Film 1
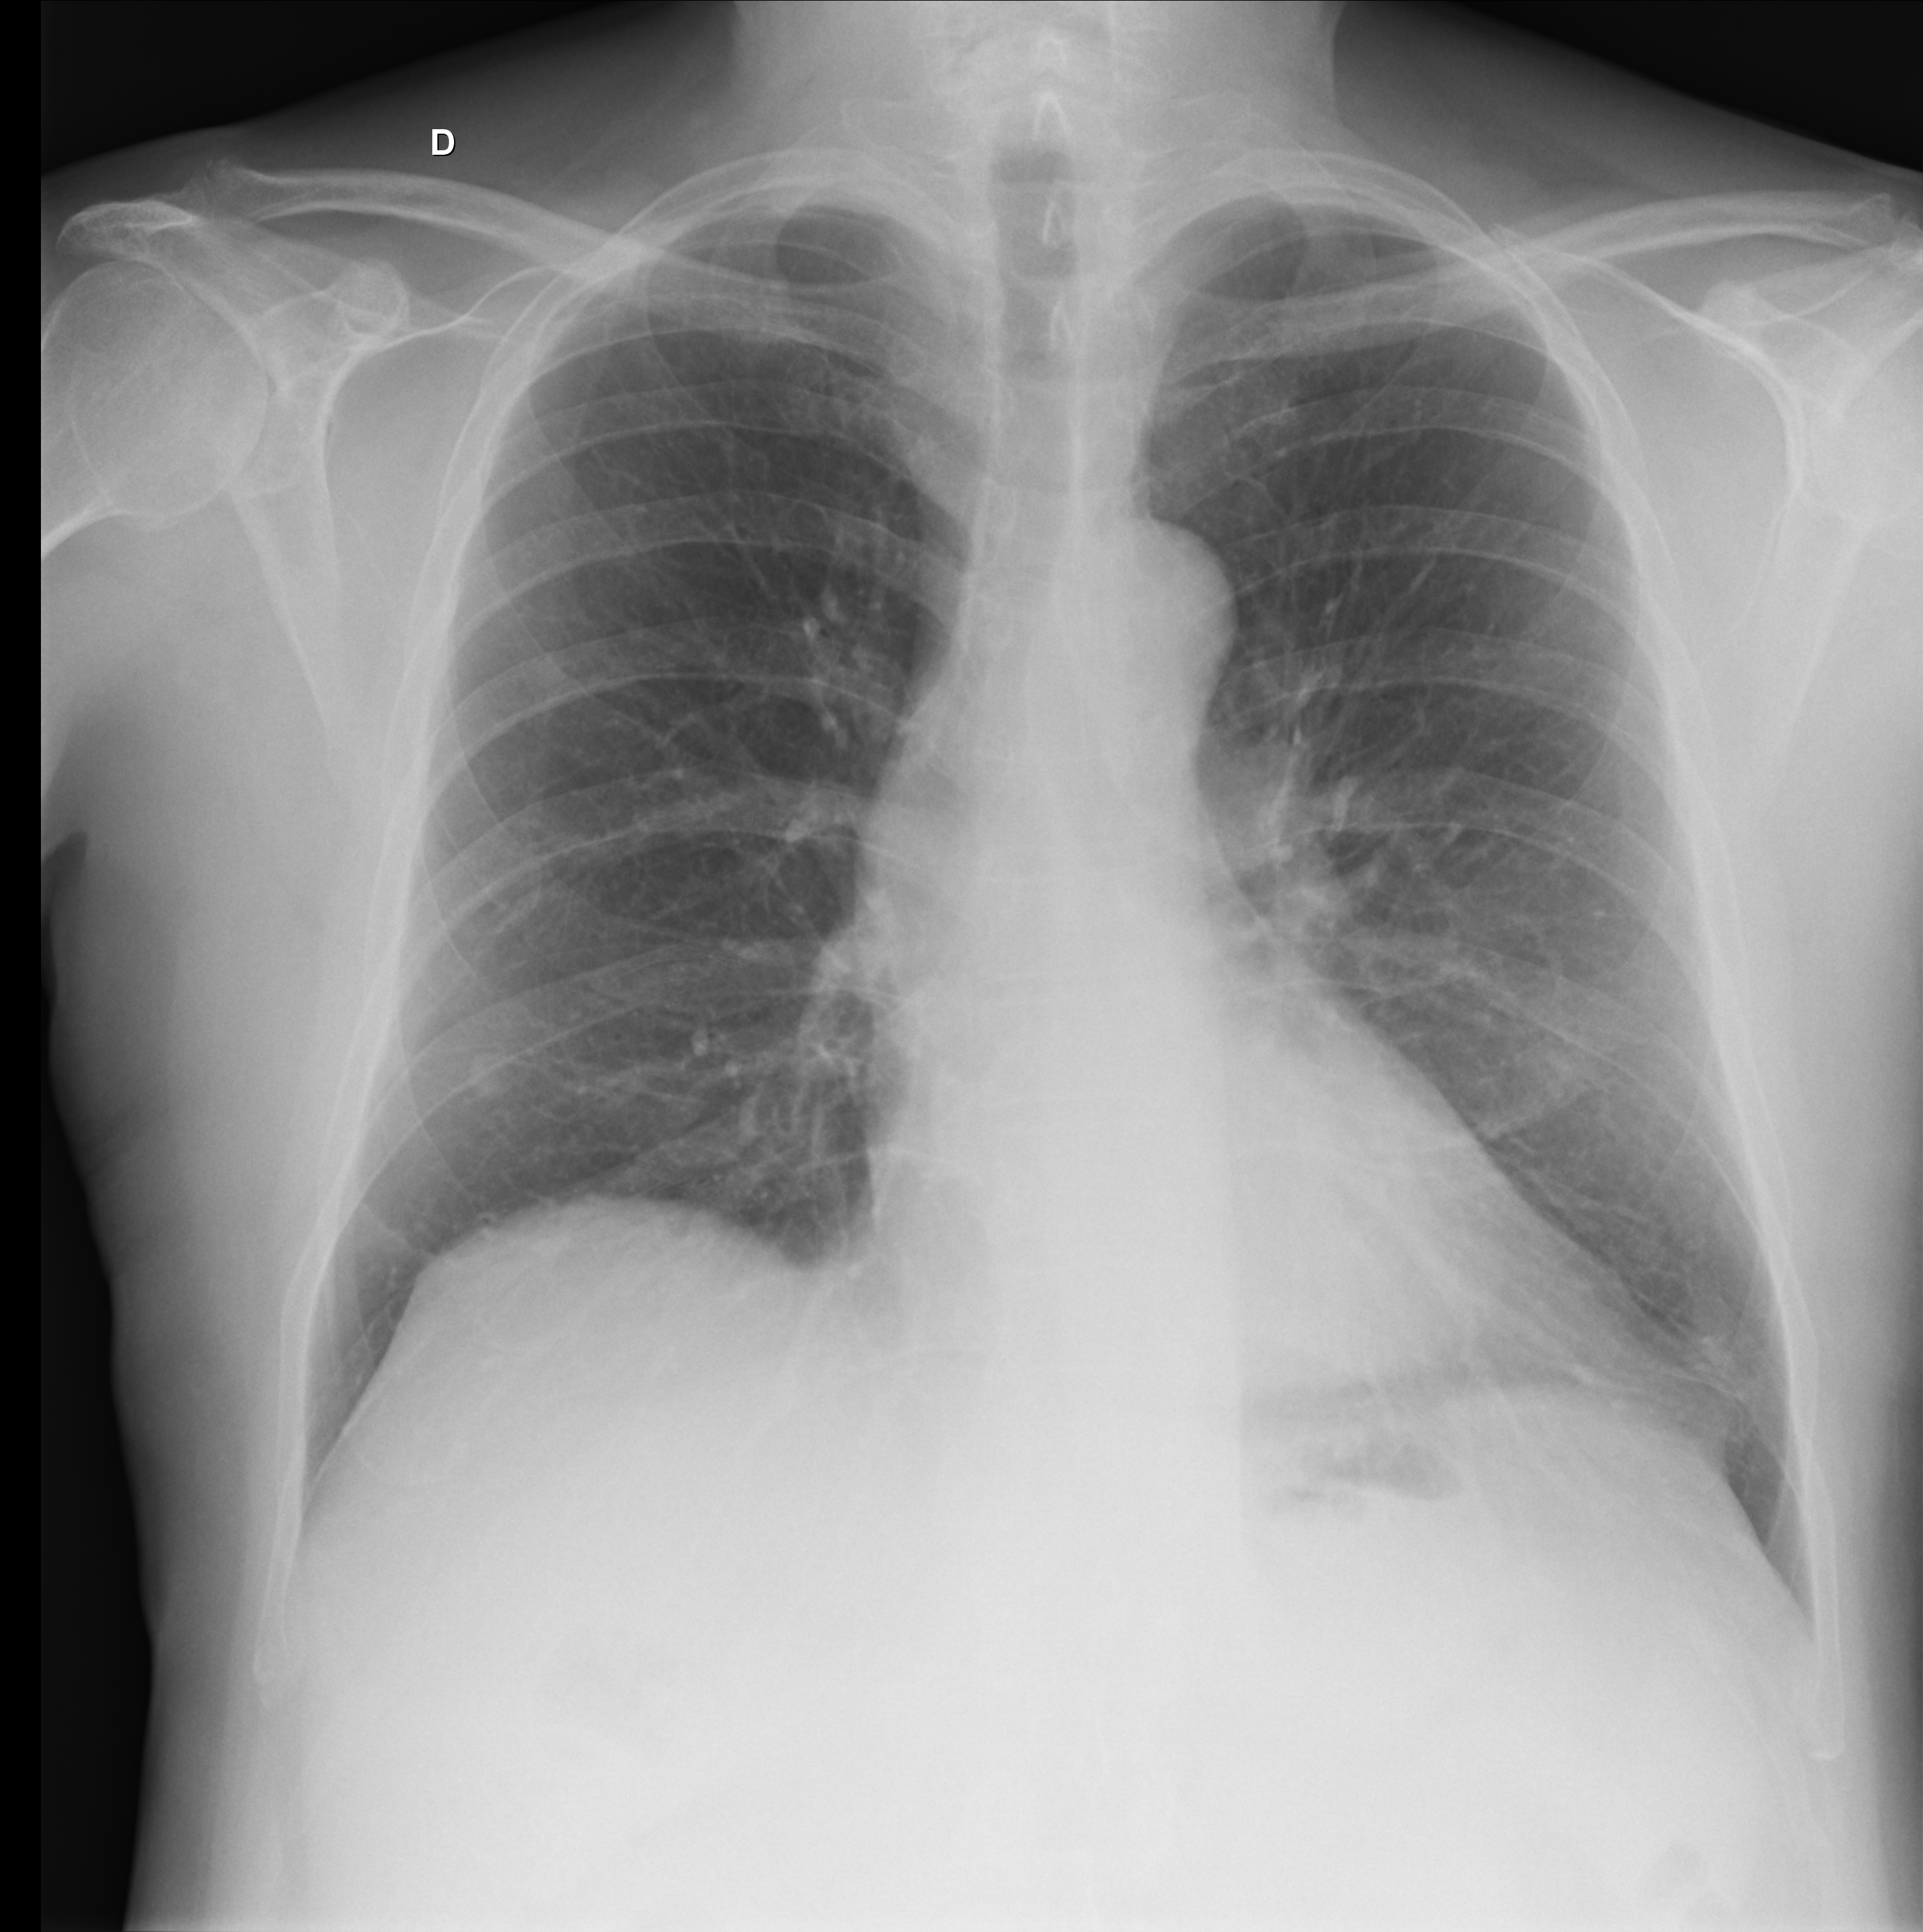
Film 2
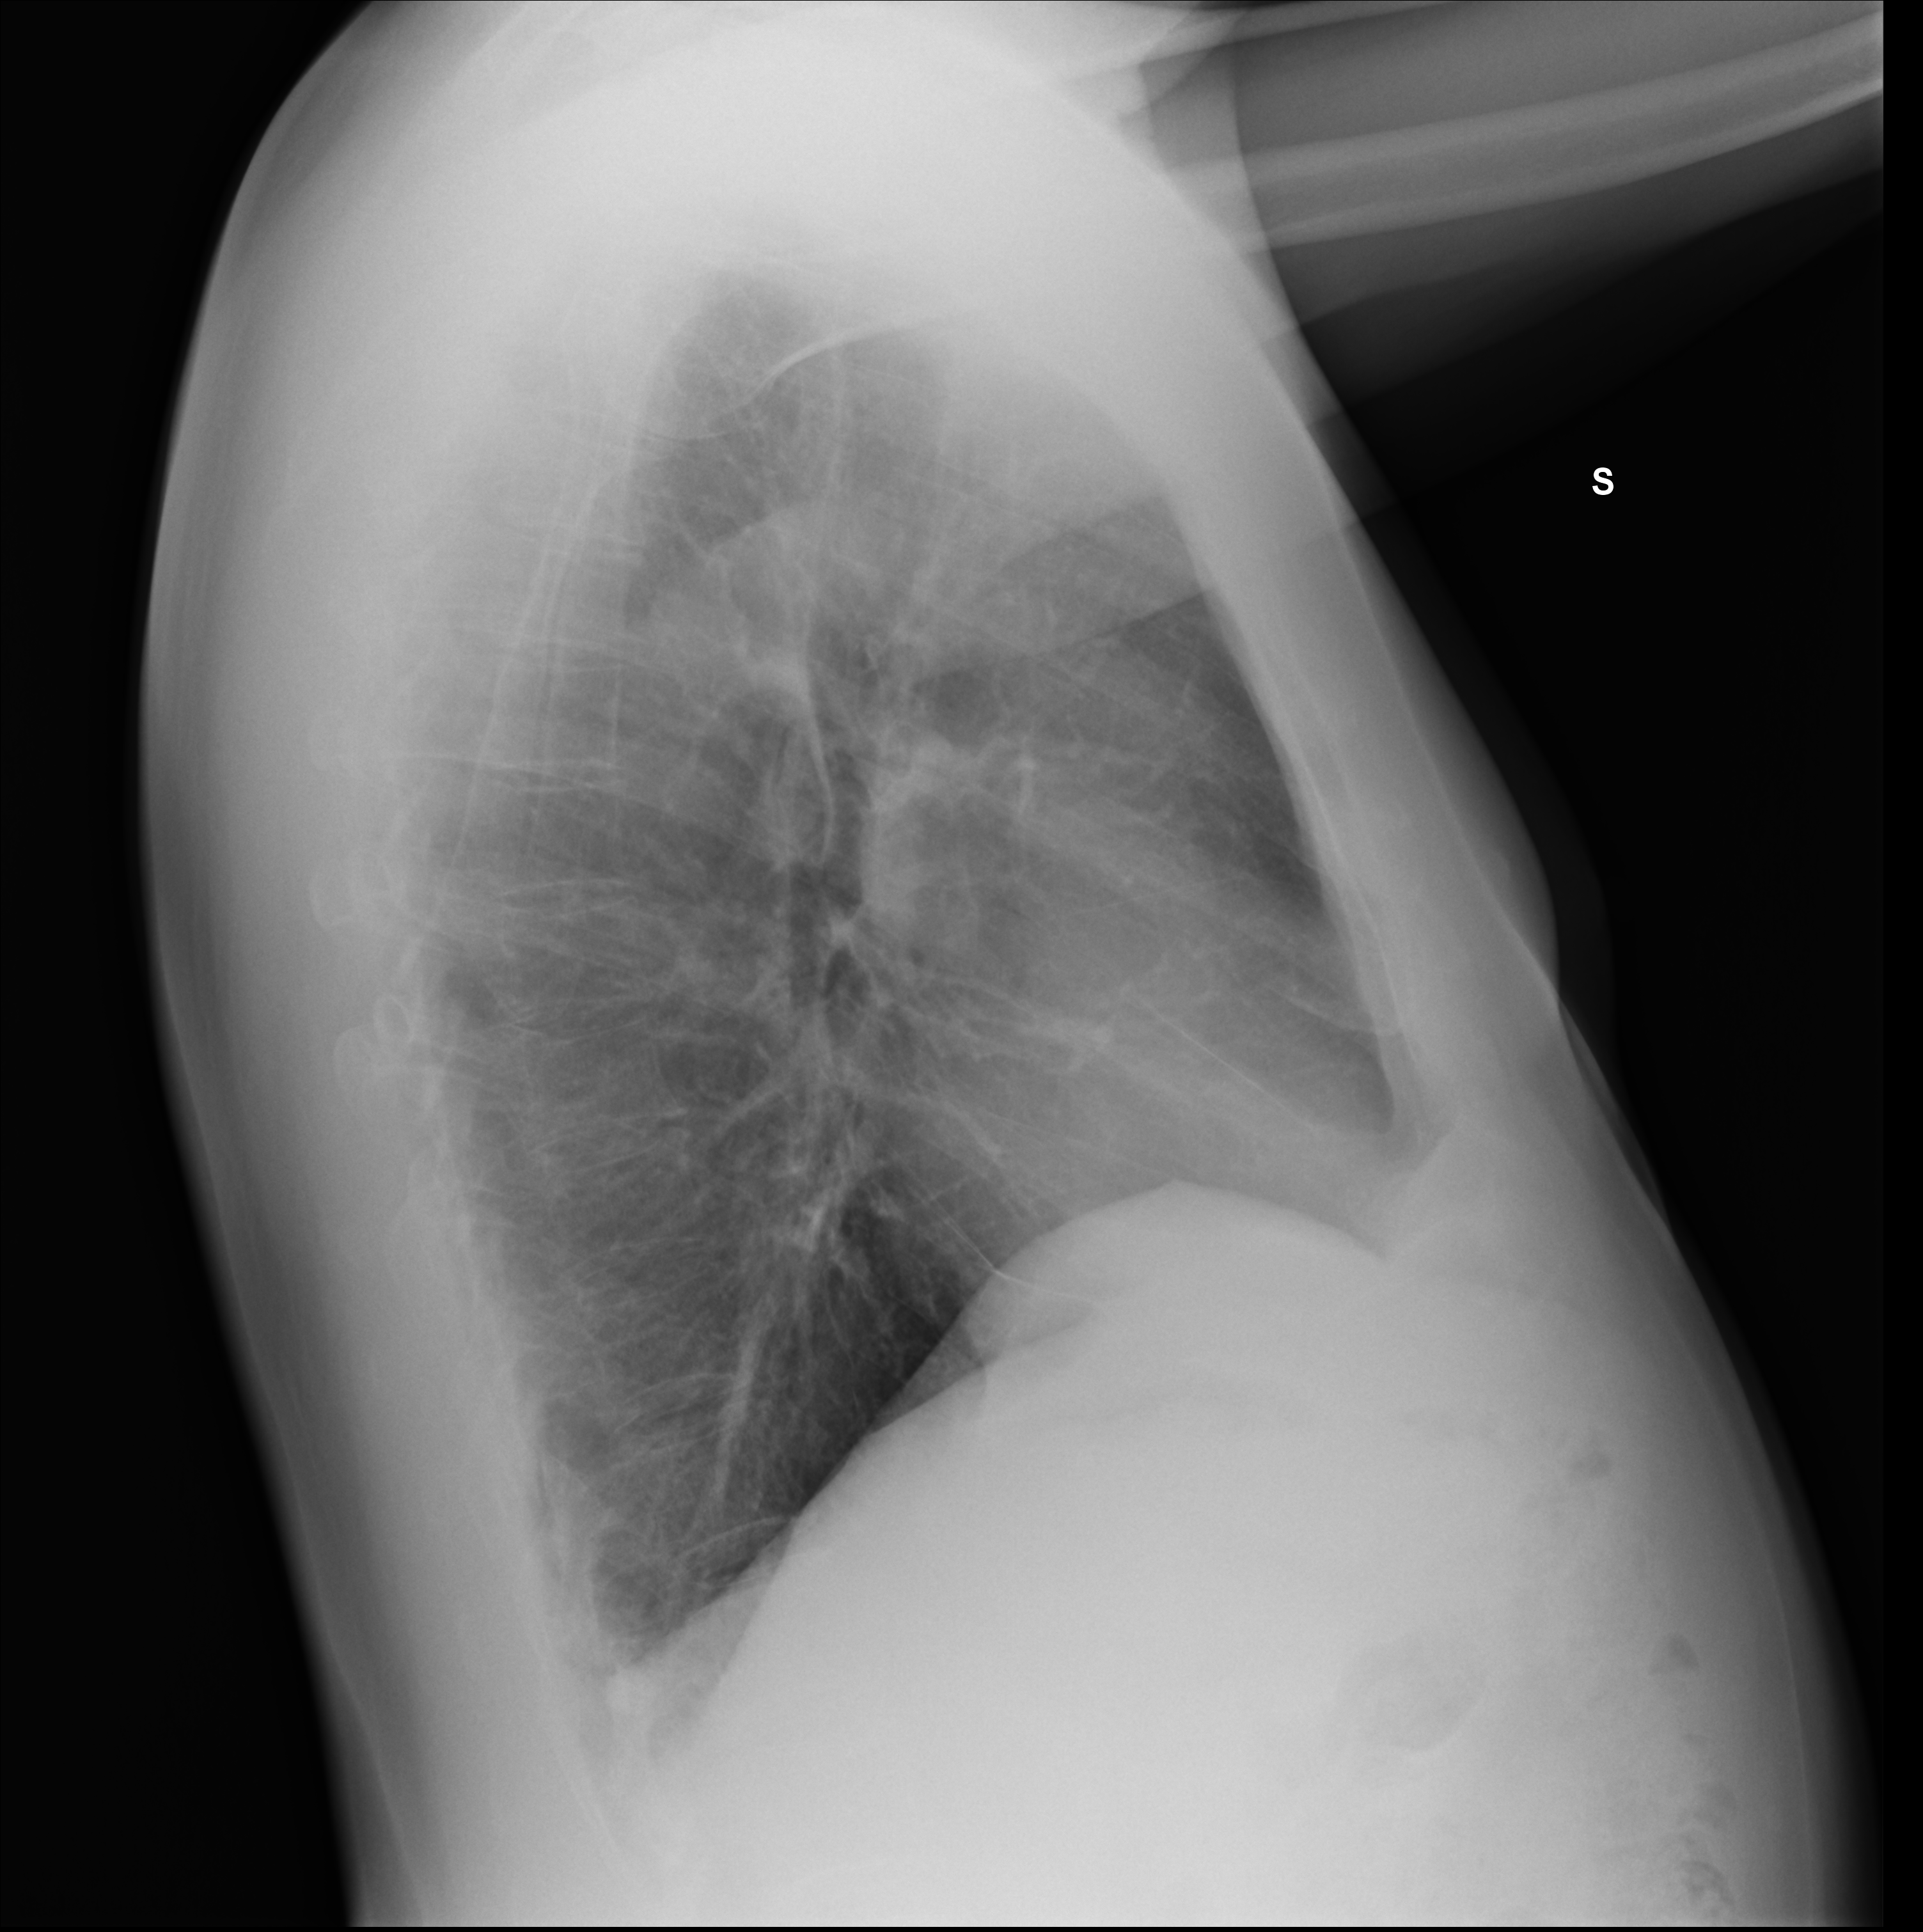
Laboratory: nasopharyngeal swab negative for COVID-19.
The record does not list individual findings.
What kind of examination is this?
Examination: chest radiography. Views: PA (Film 1), lateral (Film 2).
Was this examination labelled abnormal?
No. According to the record, there is no apparent lung pathology.